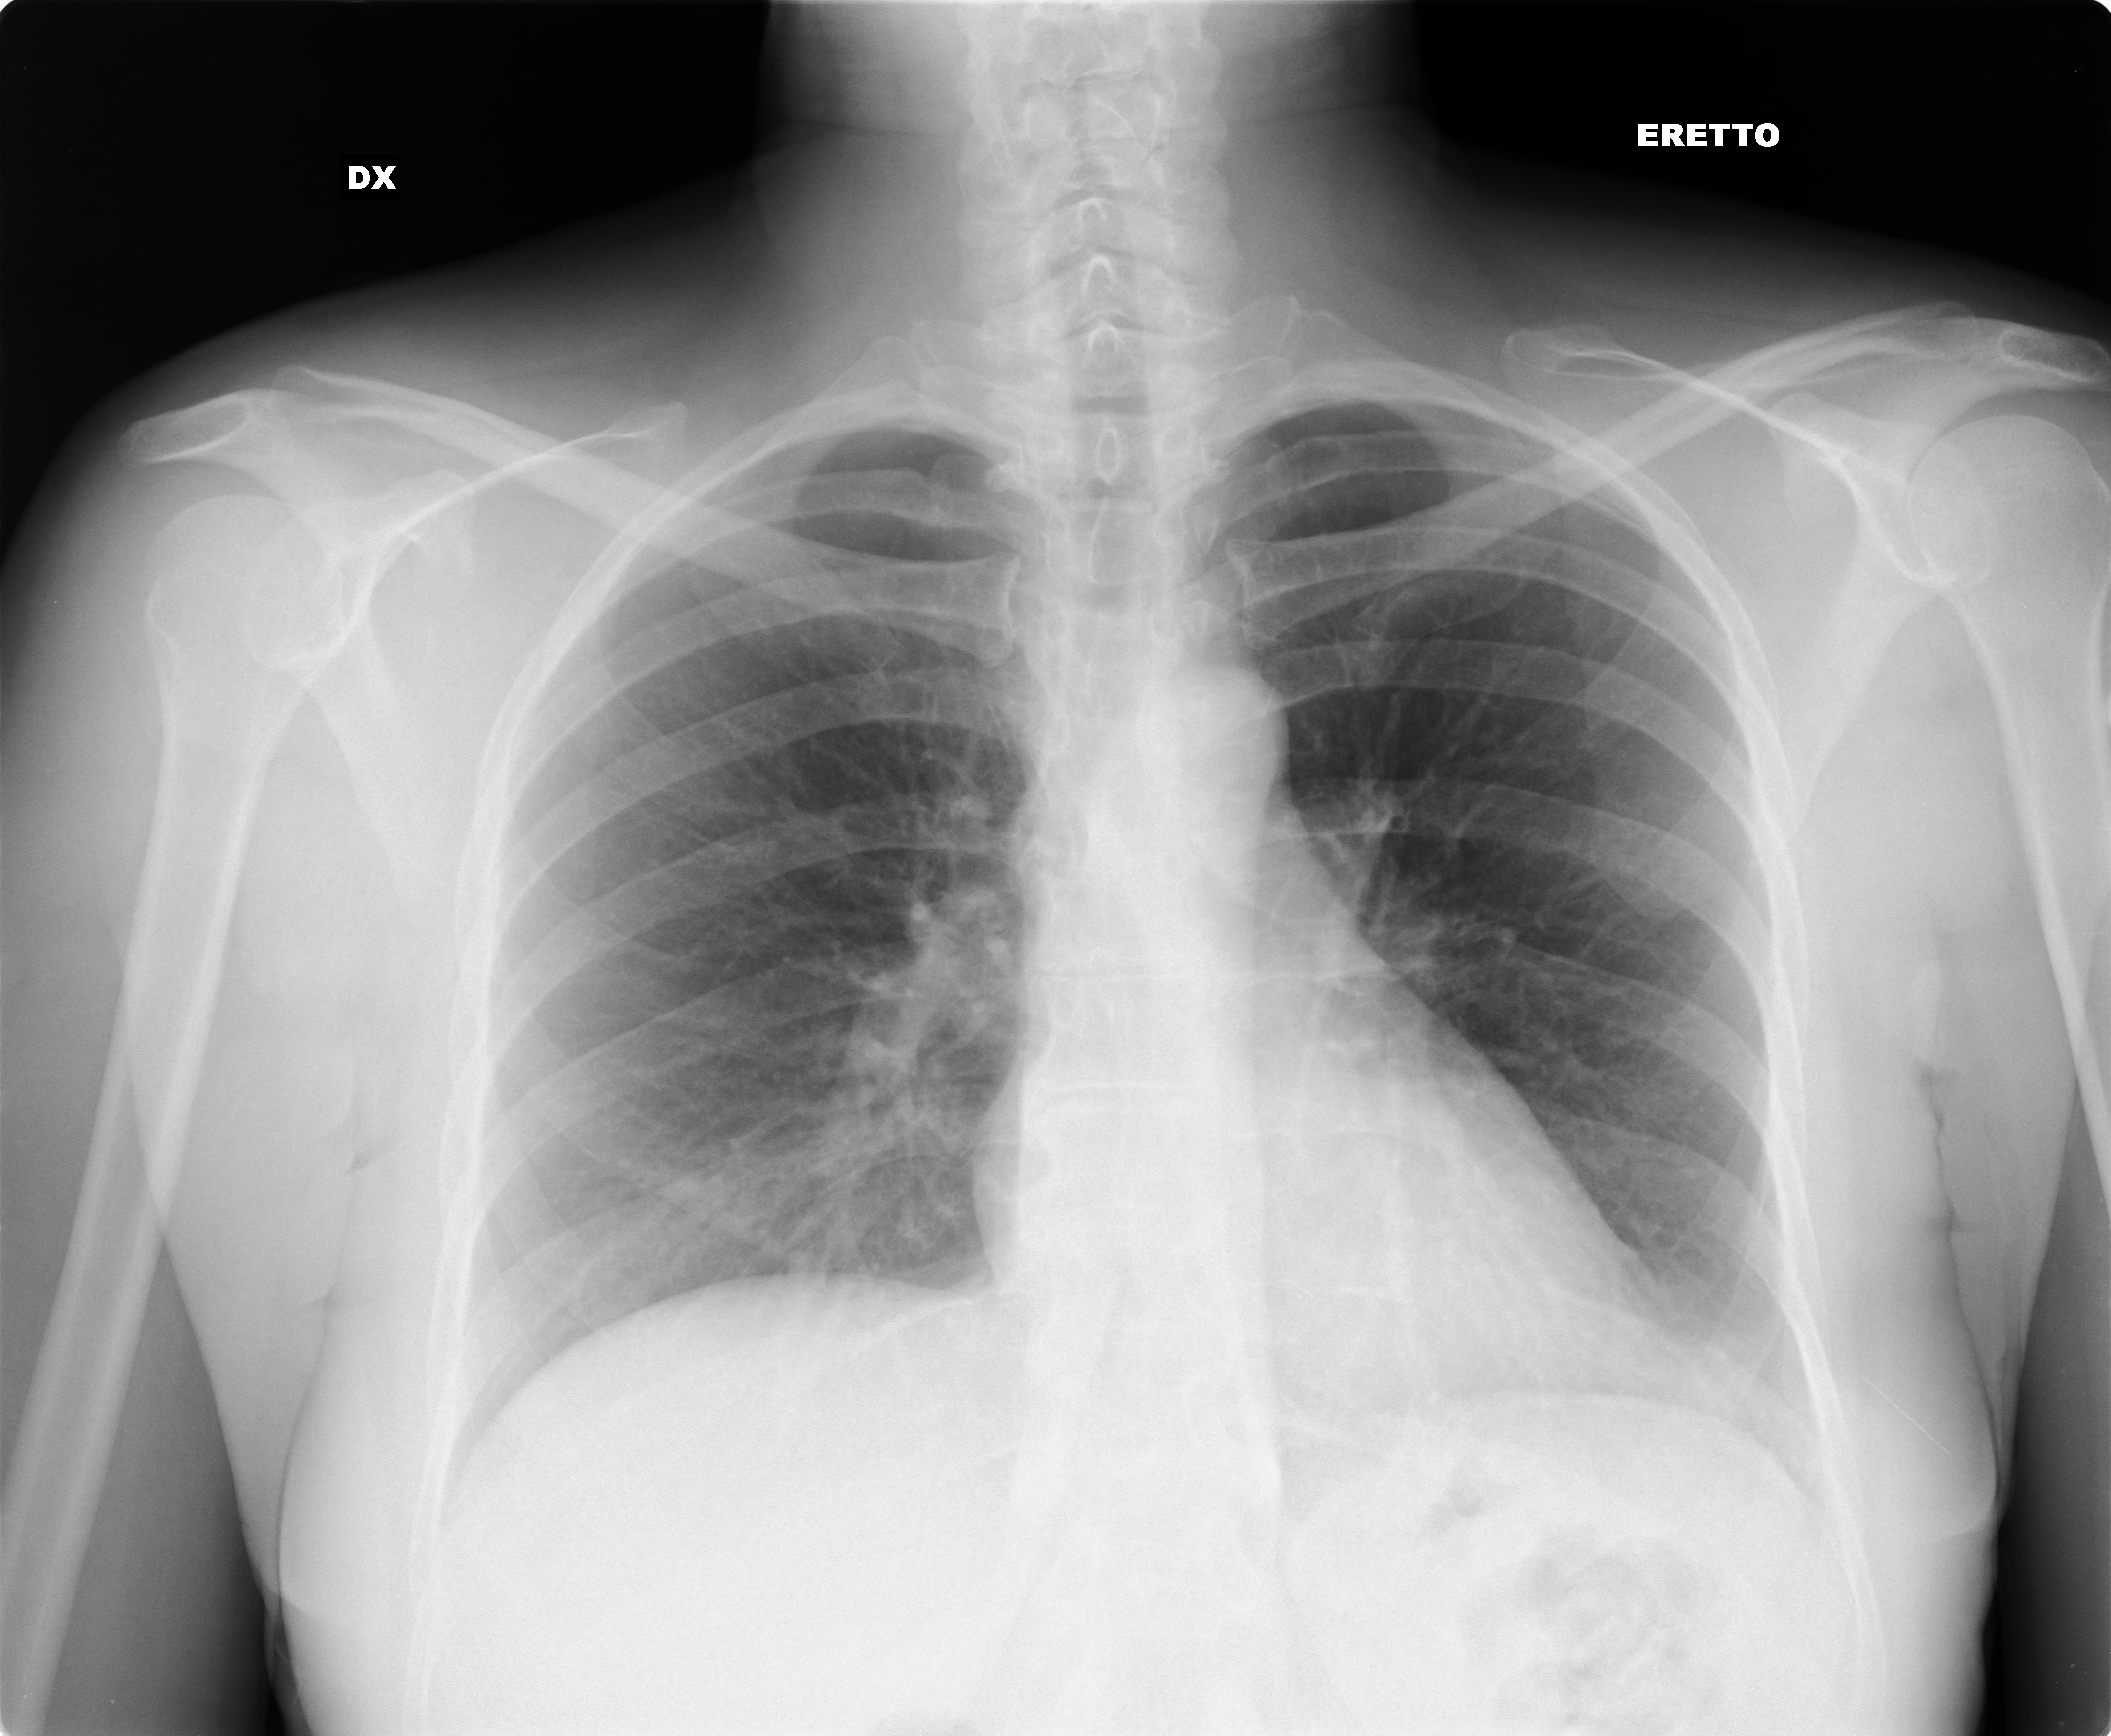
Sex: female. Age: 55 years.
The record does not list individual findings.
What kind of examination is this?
Chest X-ray.
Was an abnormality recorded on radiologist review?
No. Radiologists recorded no apparent lung abnormality.
A nasopharyngeal swab confirmed SARS-CoV-2 infection in this patient.